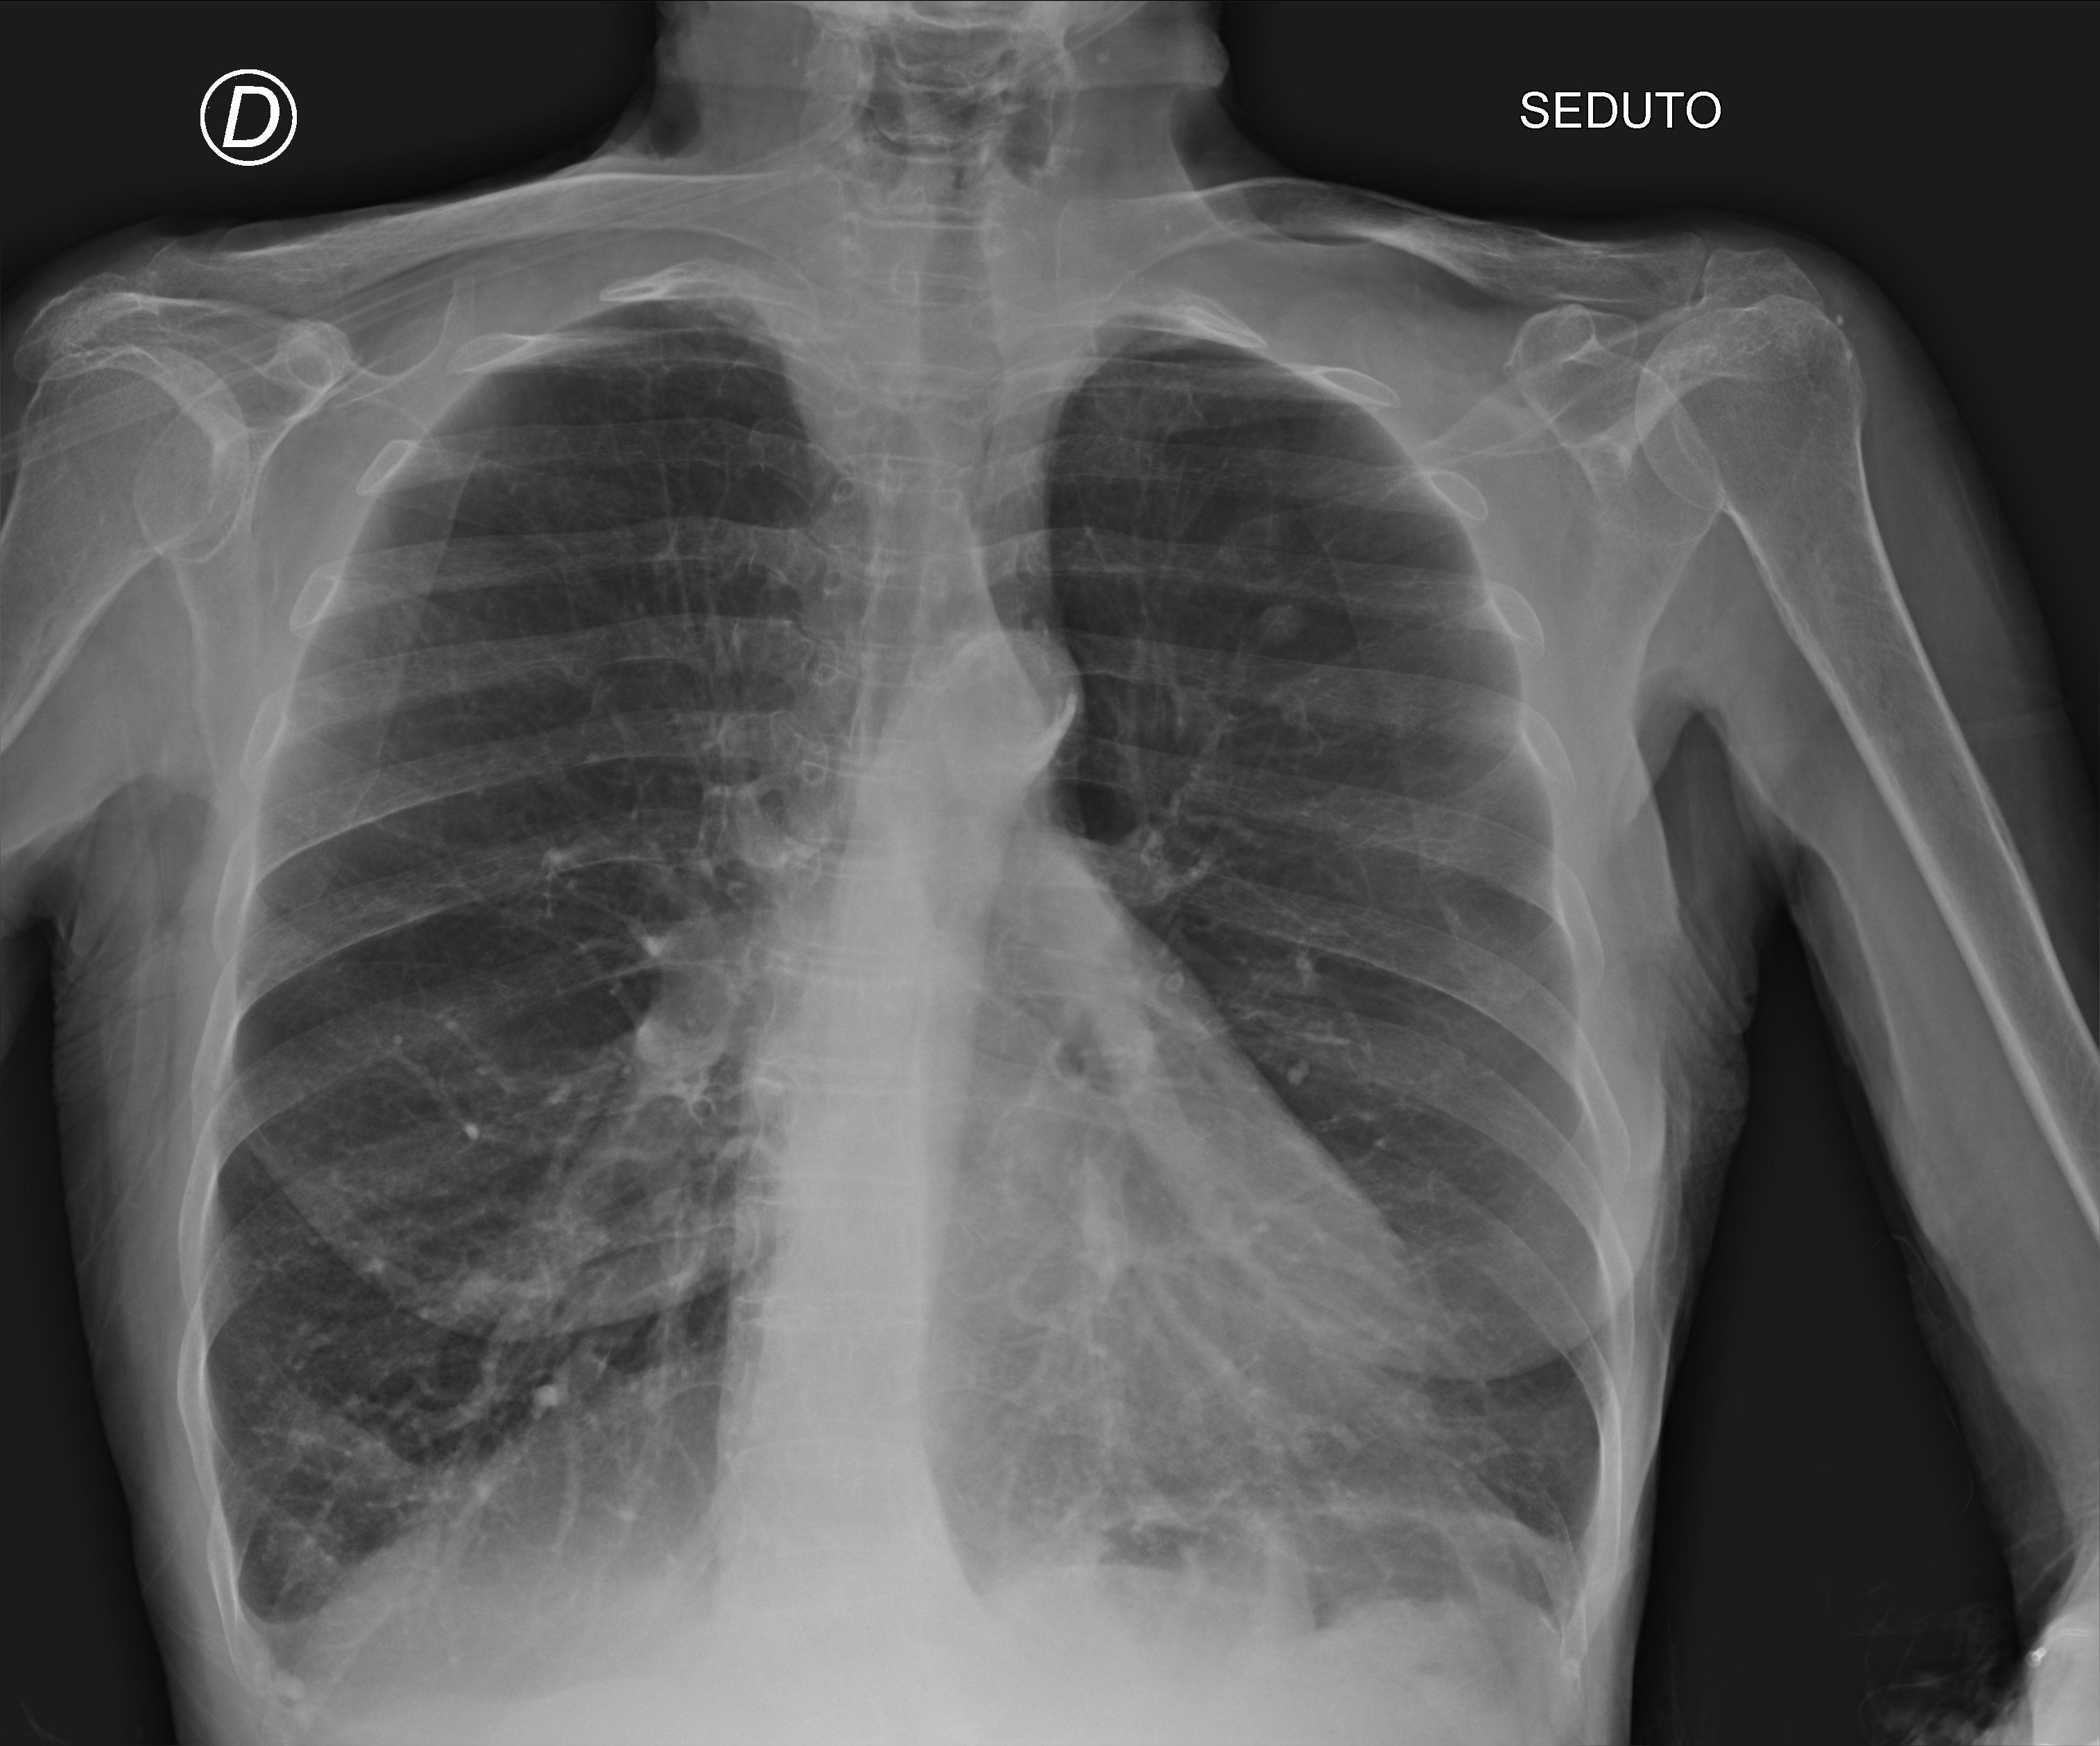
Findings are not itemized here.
{"study": "chest X-ray", "view": "anteroposterior (AP)", "sars_cov_2_swab": "negative (virus not detected)", "finding_label": "radiological finding recorded"}